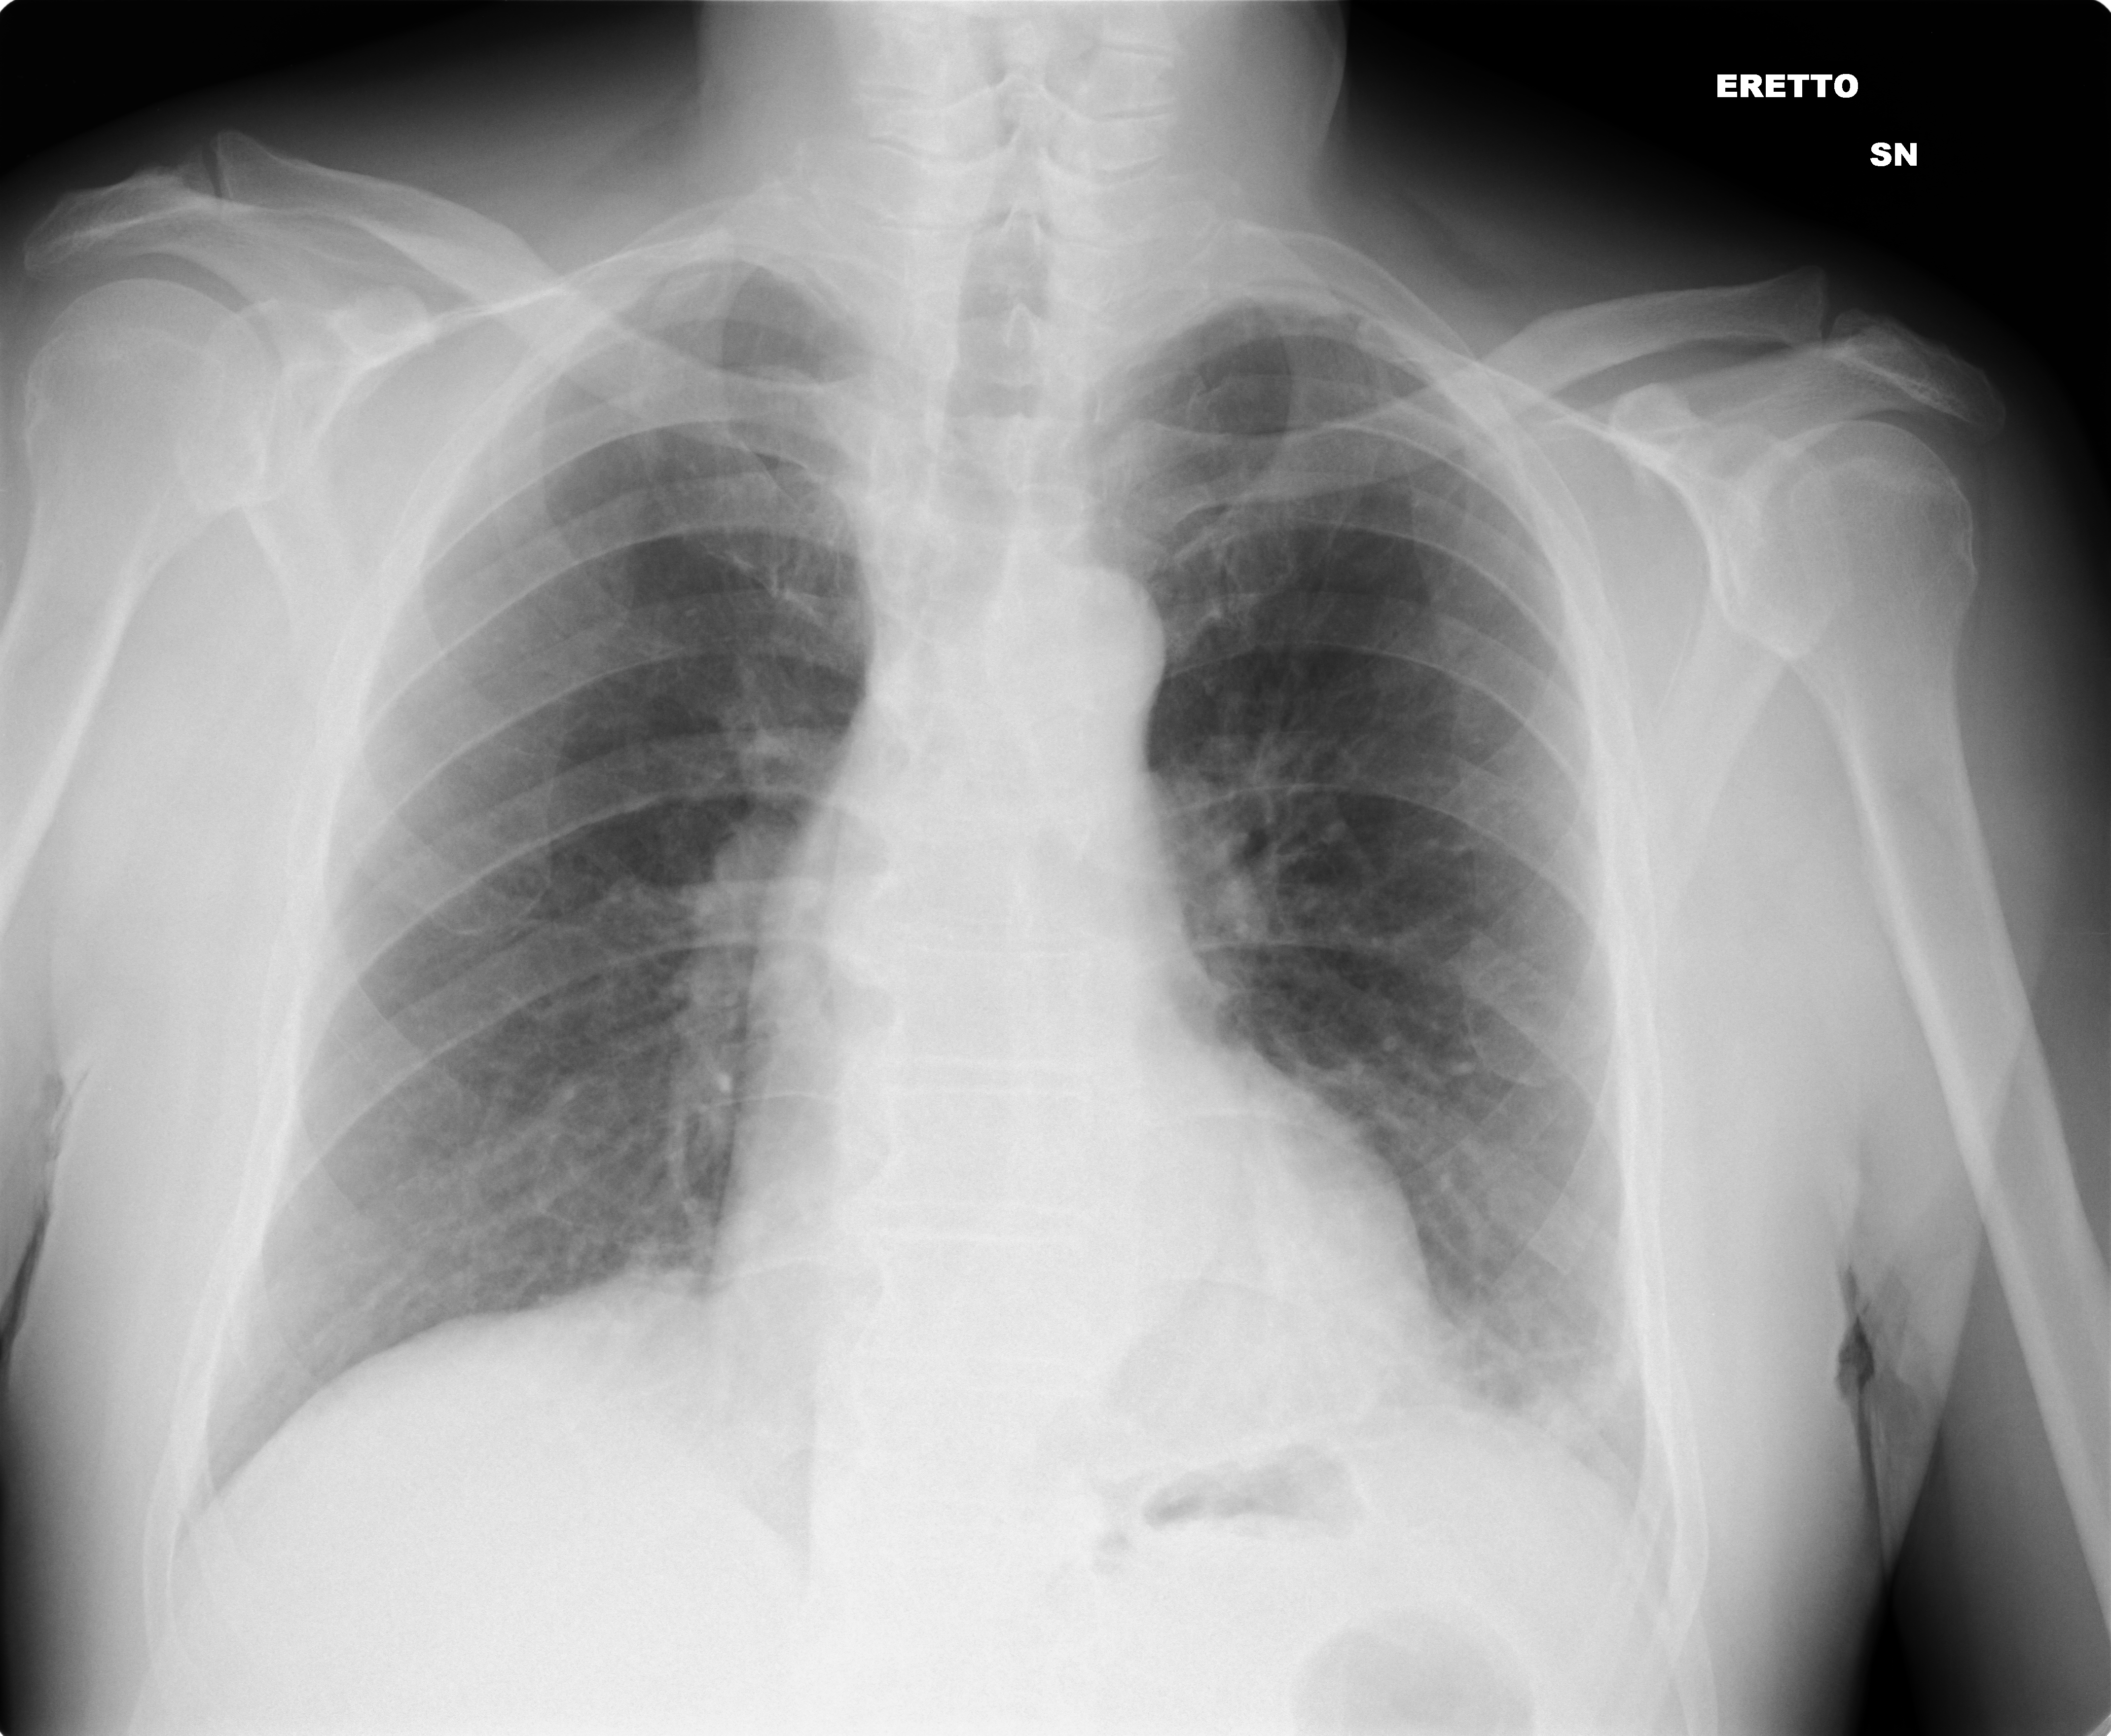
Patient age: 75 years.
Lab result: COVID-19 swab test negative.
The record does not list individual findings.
{"study": "CXR", "patient_sex": "male", "radiologist_label": "no apparent lung finding recorded"}